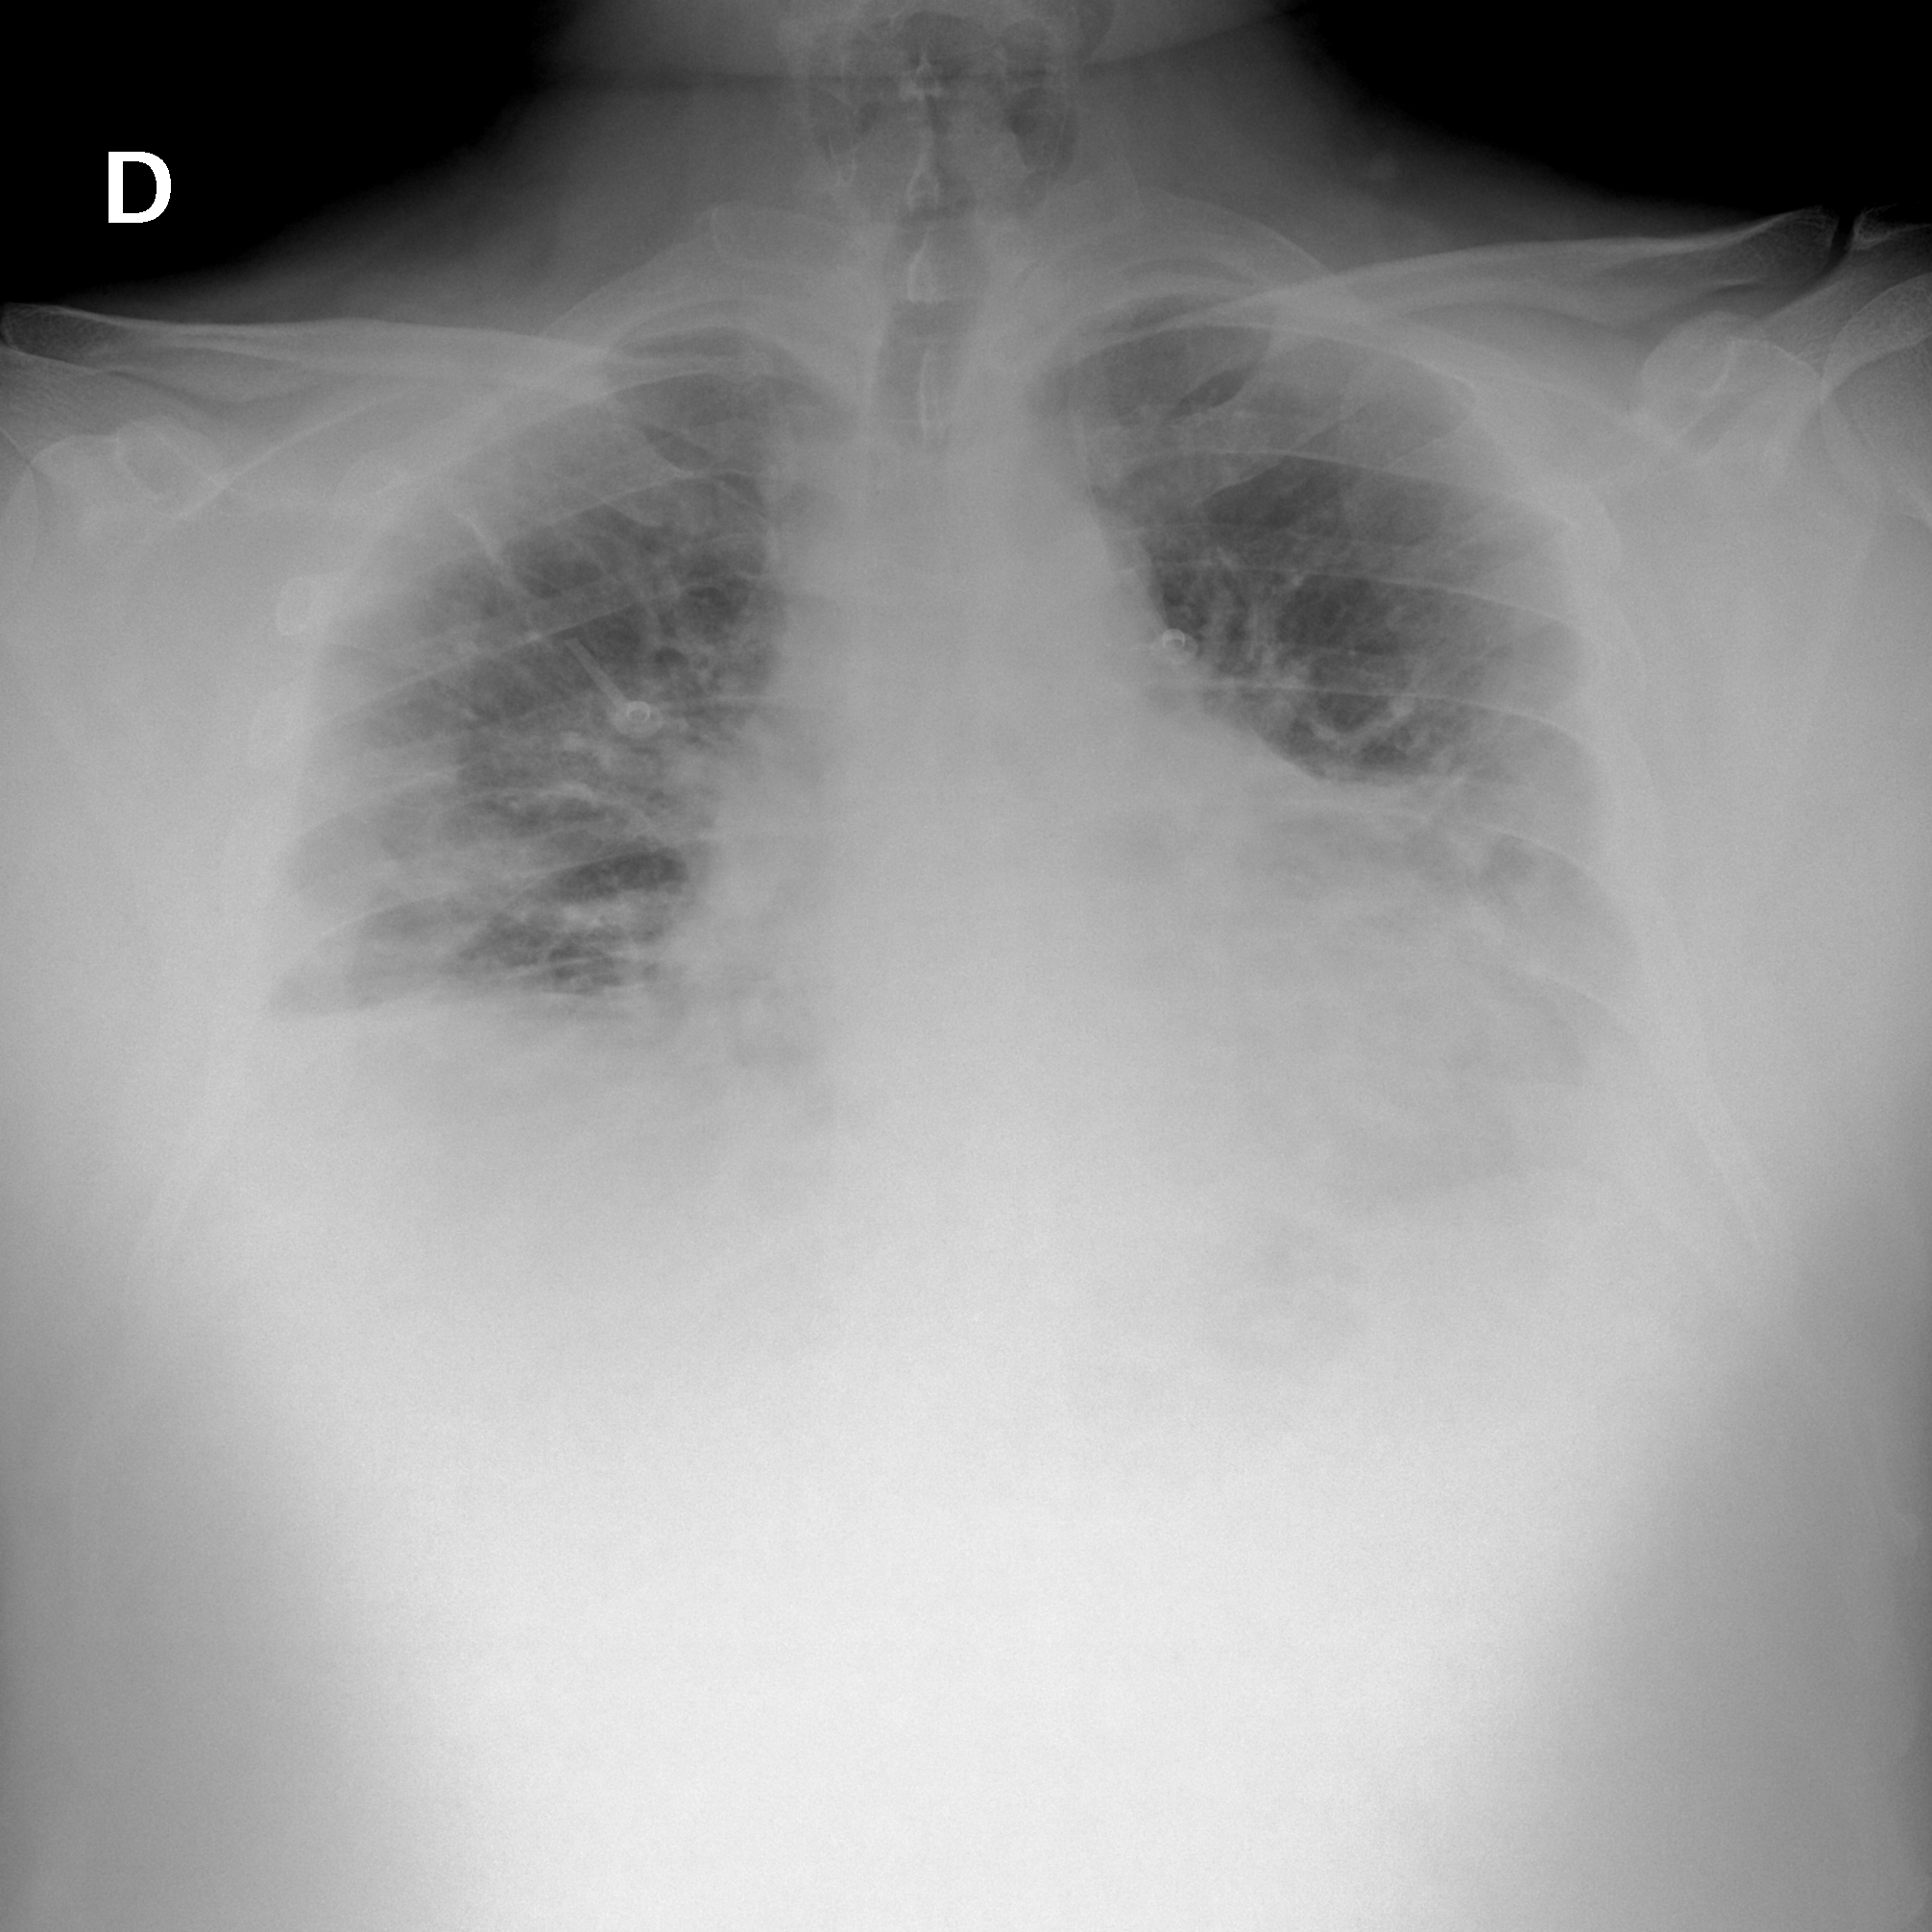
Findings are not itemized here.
Radiograph of the thorax, AP (anteroposterior) projection.
The patient's COVID-19 swab test came back positive.